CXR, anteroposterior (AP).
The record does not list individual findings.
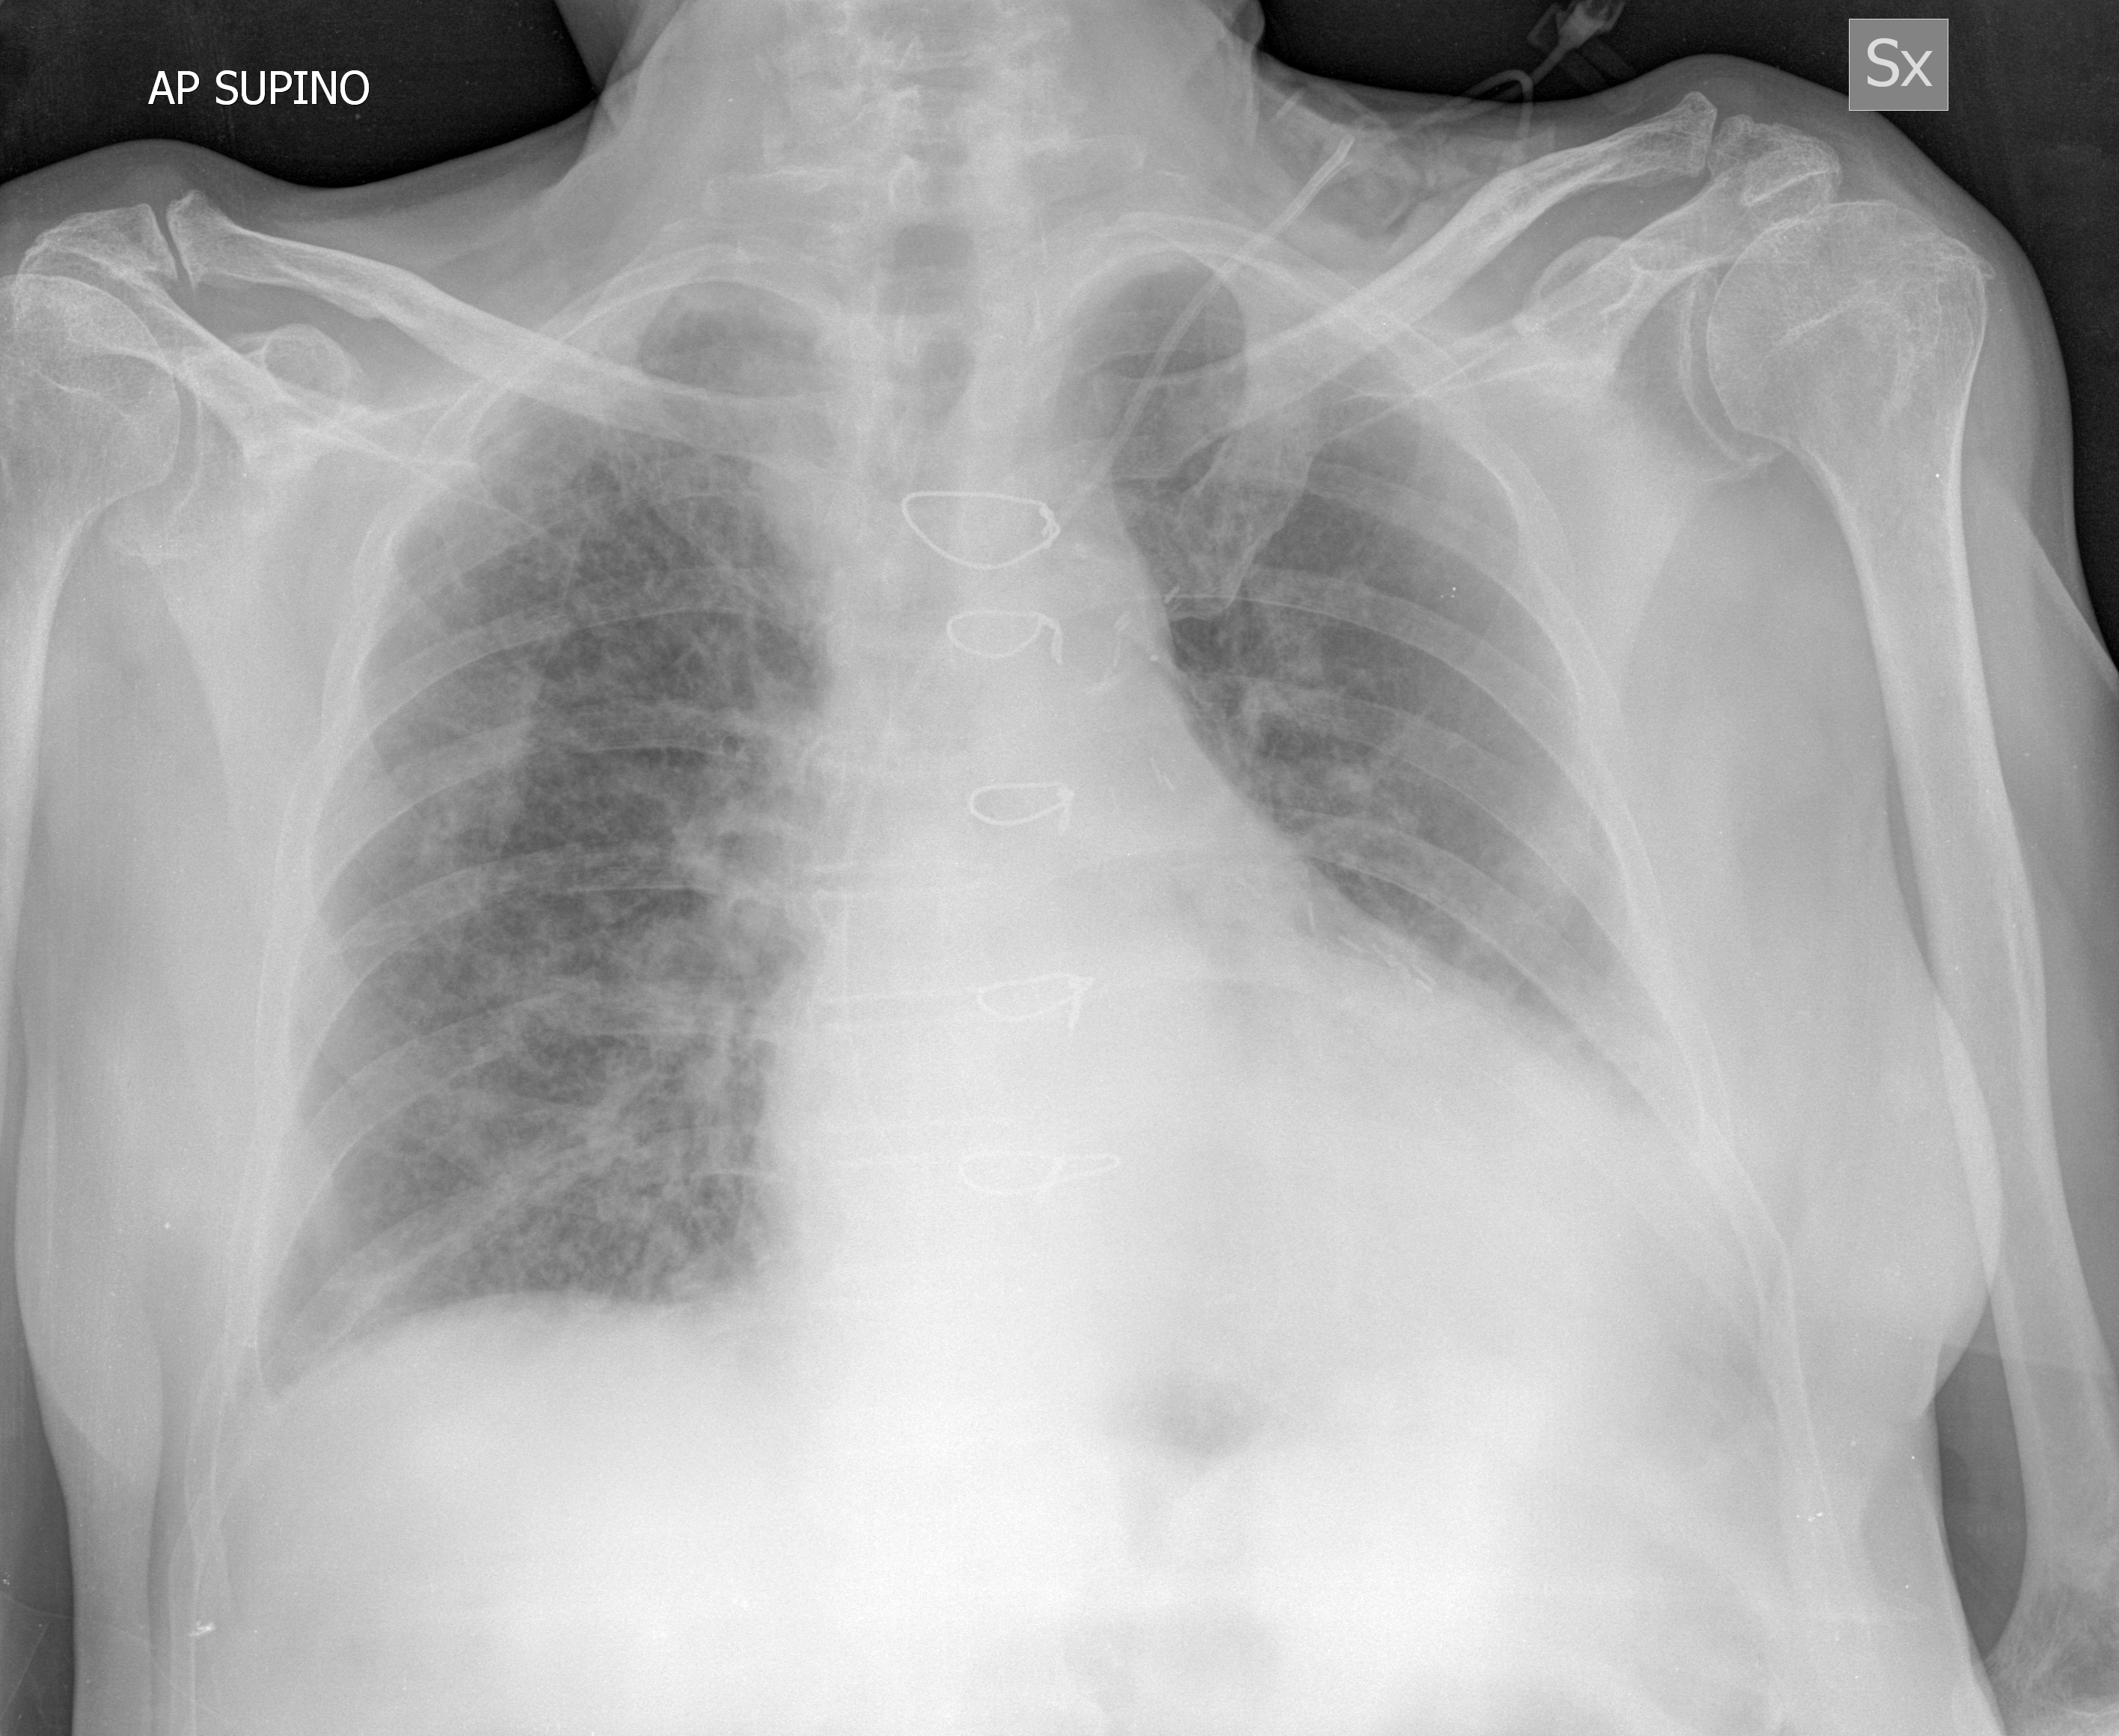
A nasopharyngeal swab confirmed SARS-CoV-2 infection in this patient.